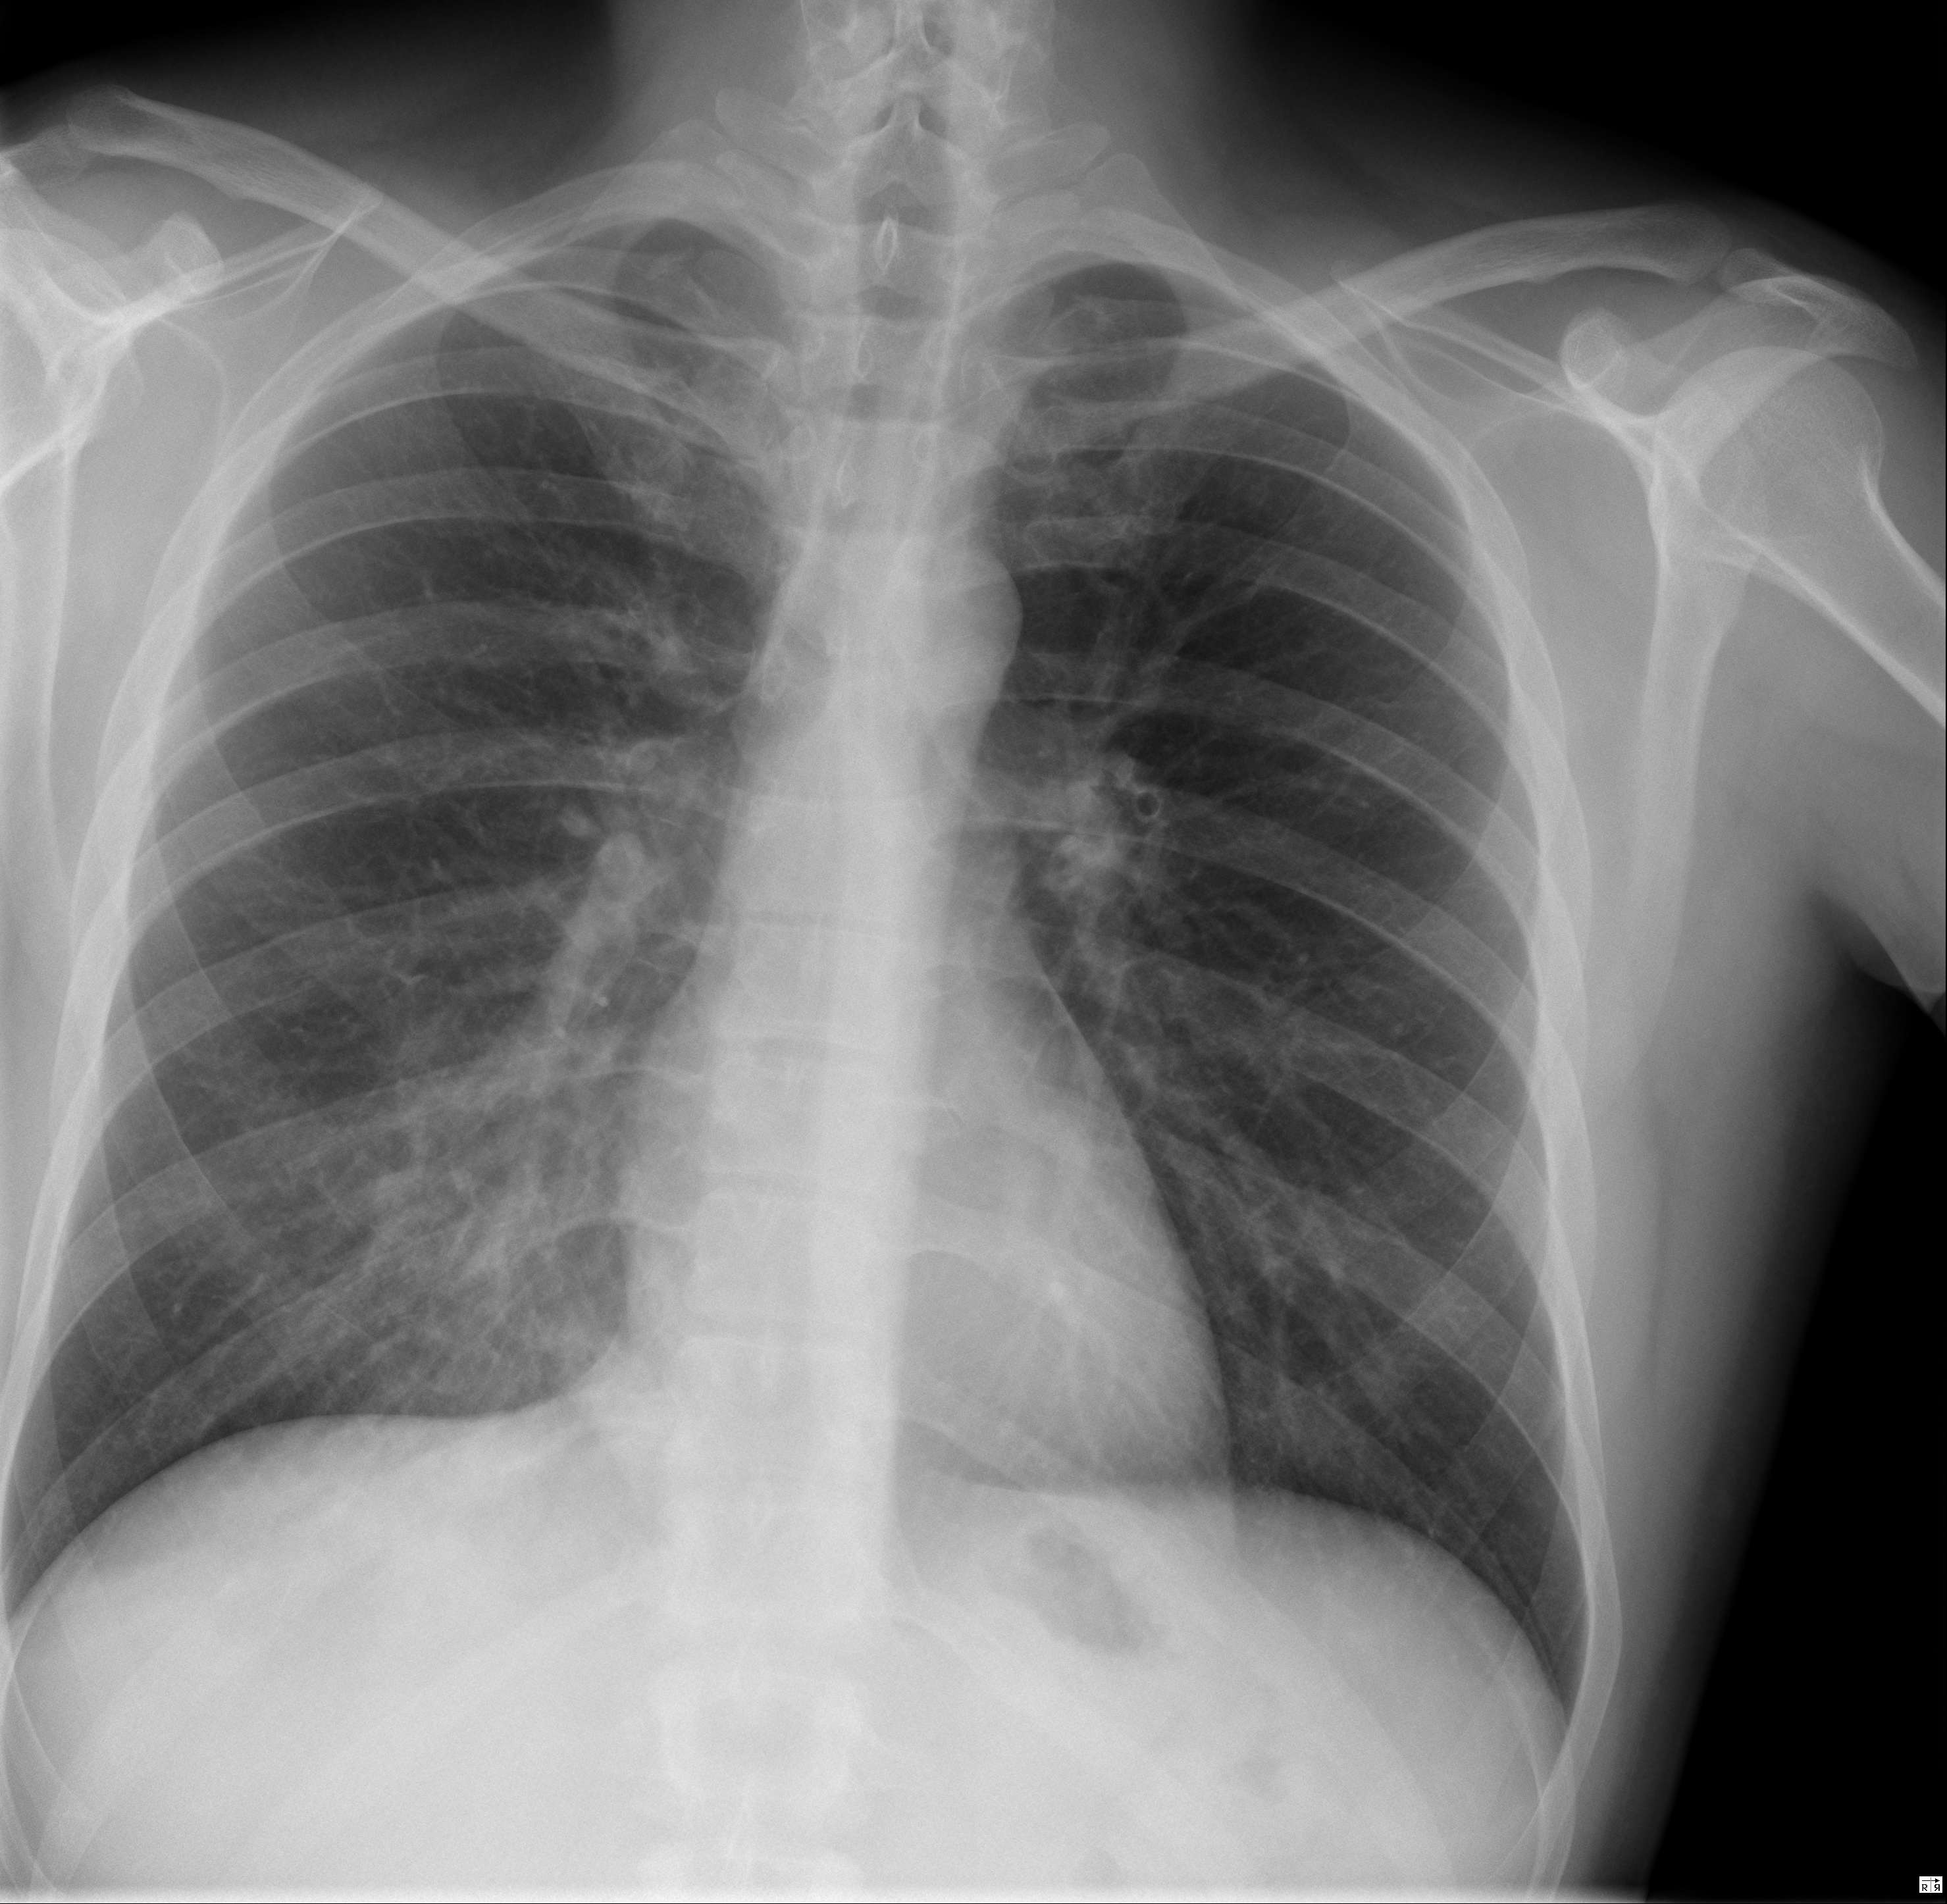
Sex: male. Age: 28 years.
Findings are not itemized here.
CXR, posteroanterior (PA).
The nasopharyngeal swab was positive for SARS-CoV-2.